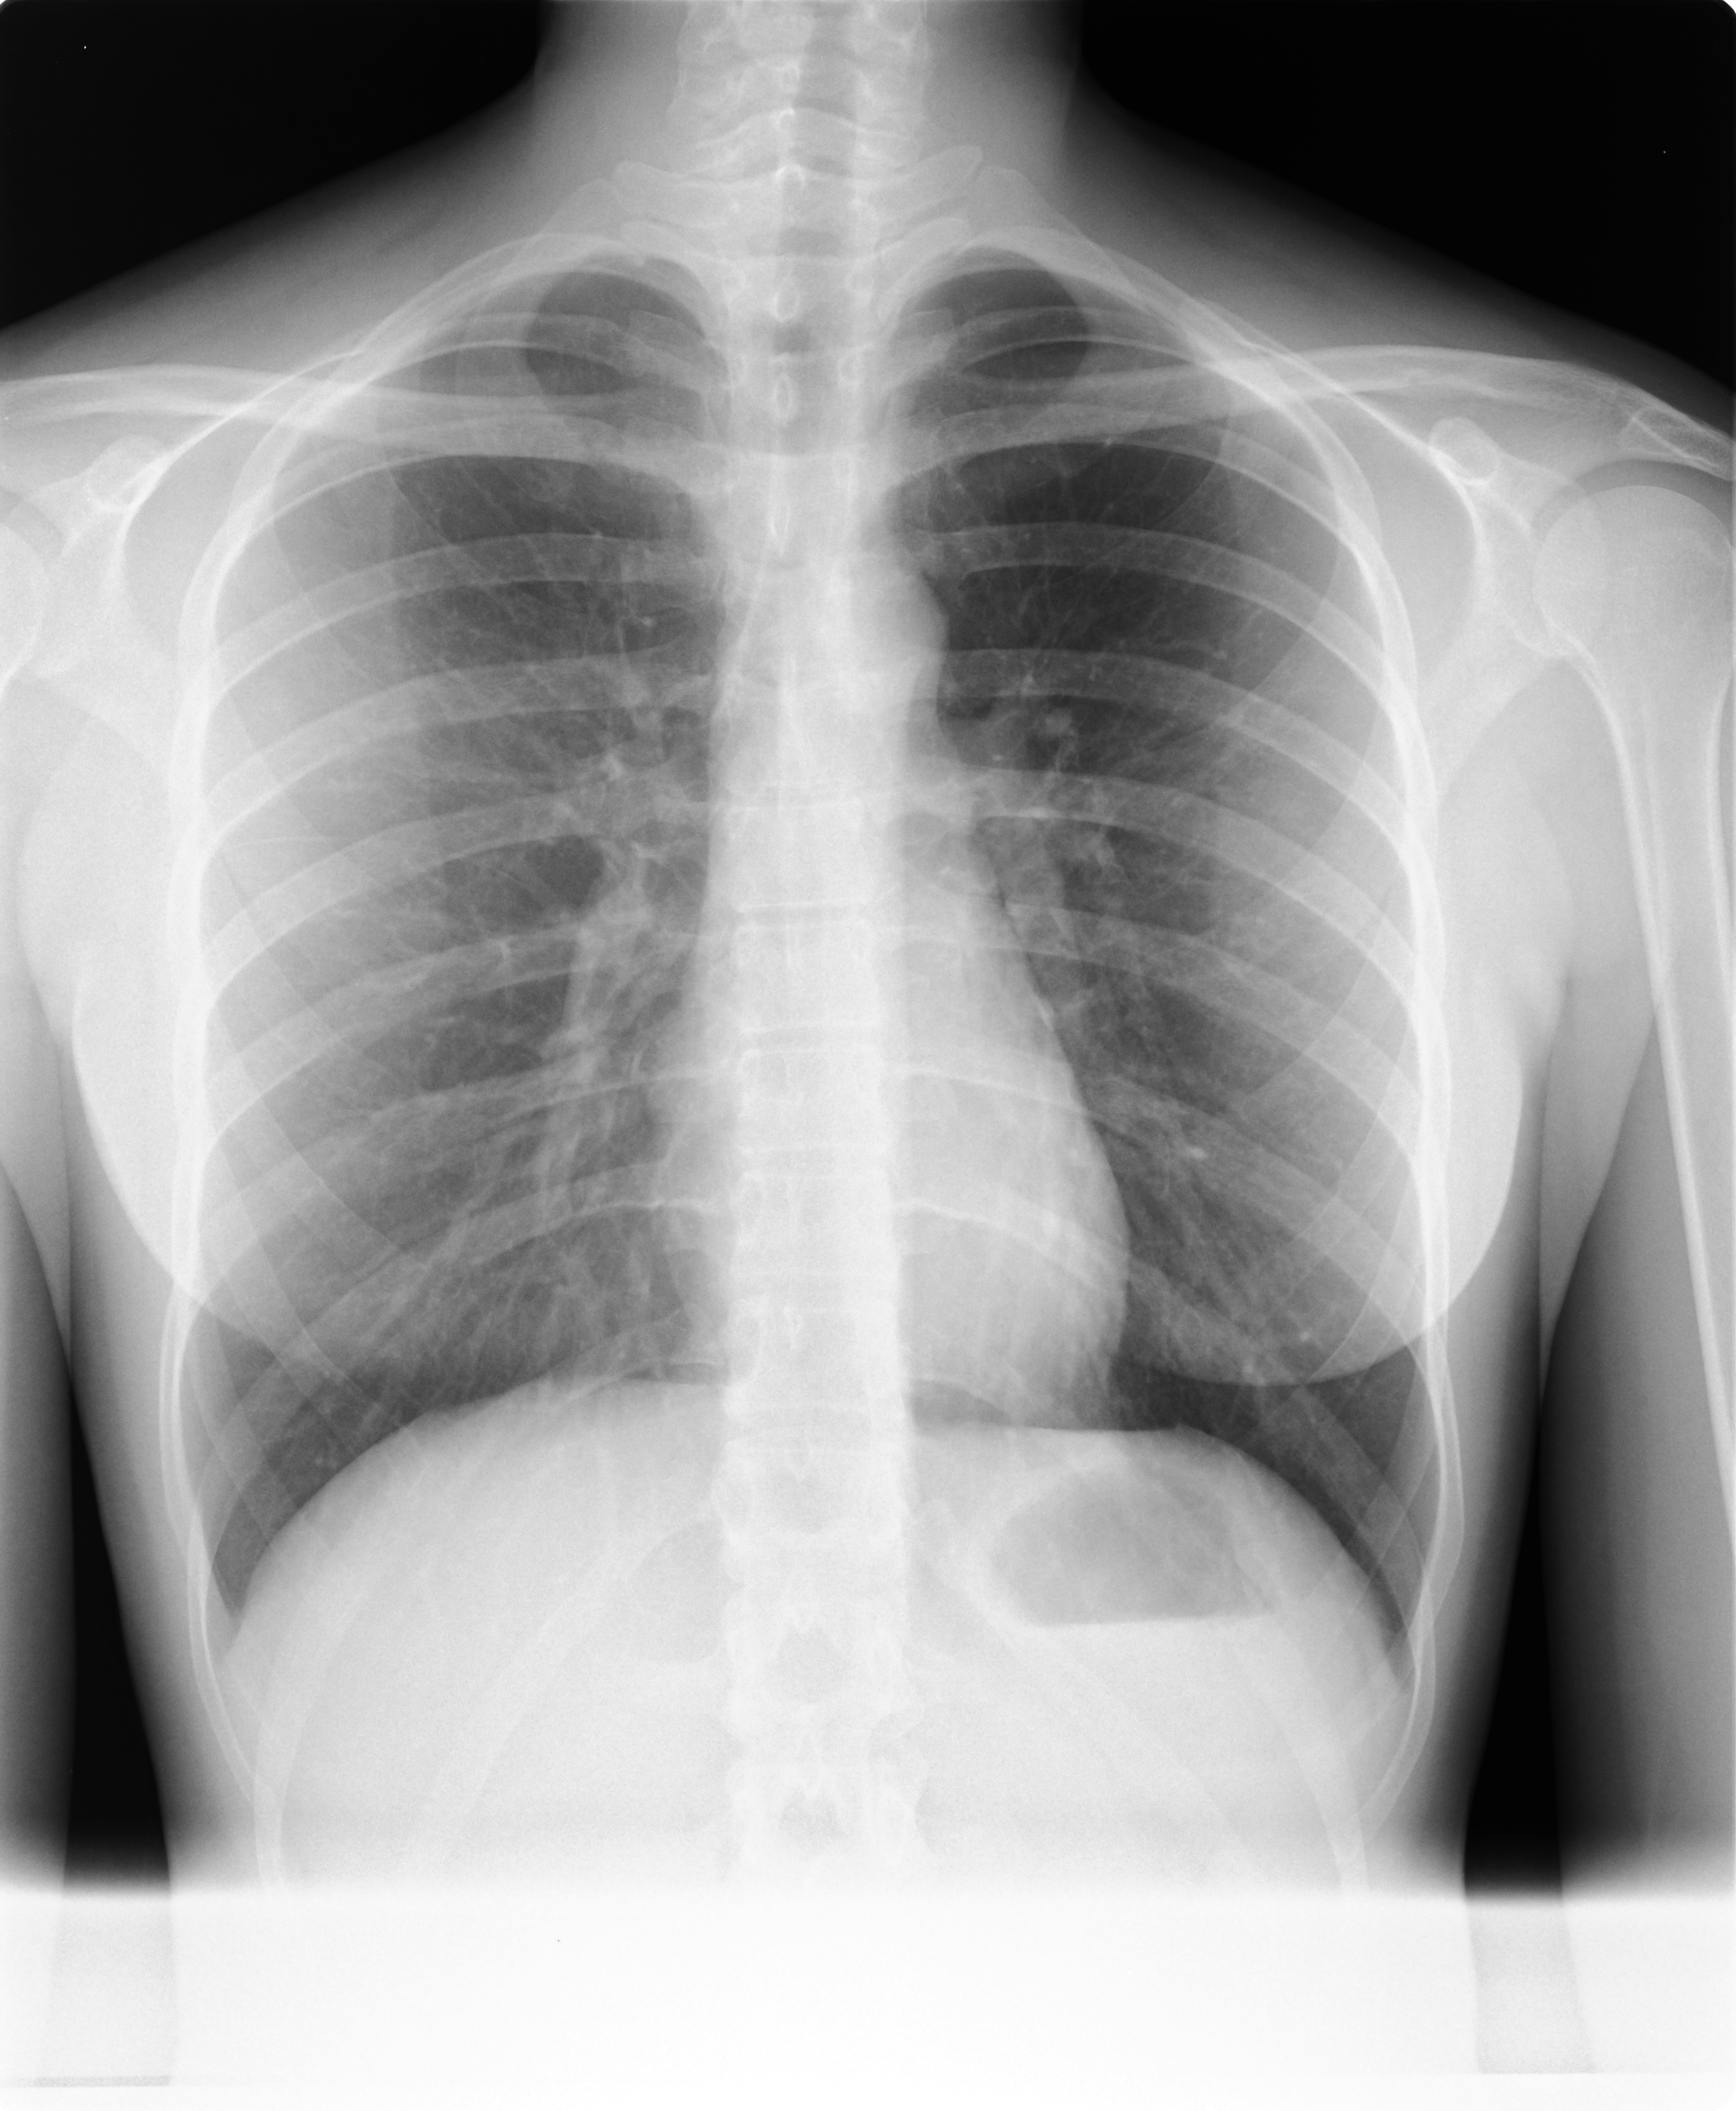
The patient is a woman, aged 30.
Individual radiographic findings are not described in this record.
This is a radiograph of the chest.
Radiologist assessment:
No apparent lung abnormality.
SARS-CoV-2 swab:
Negative.